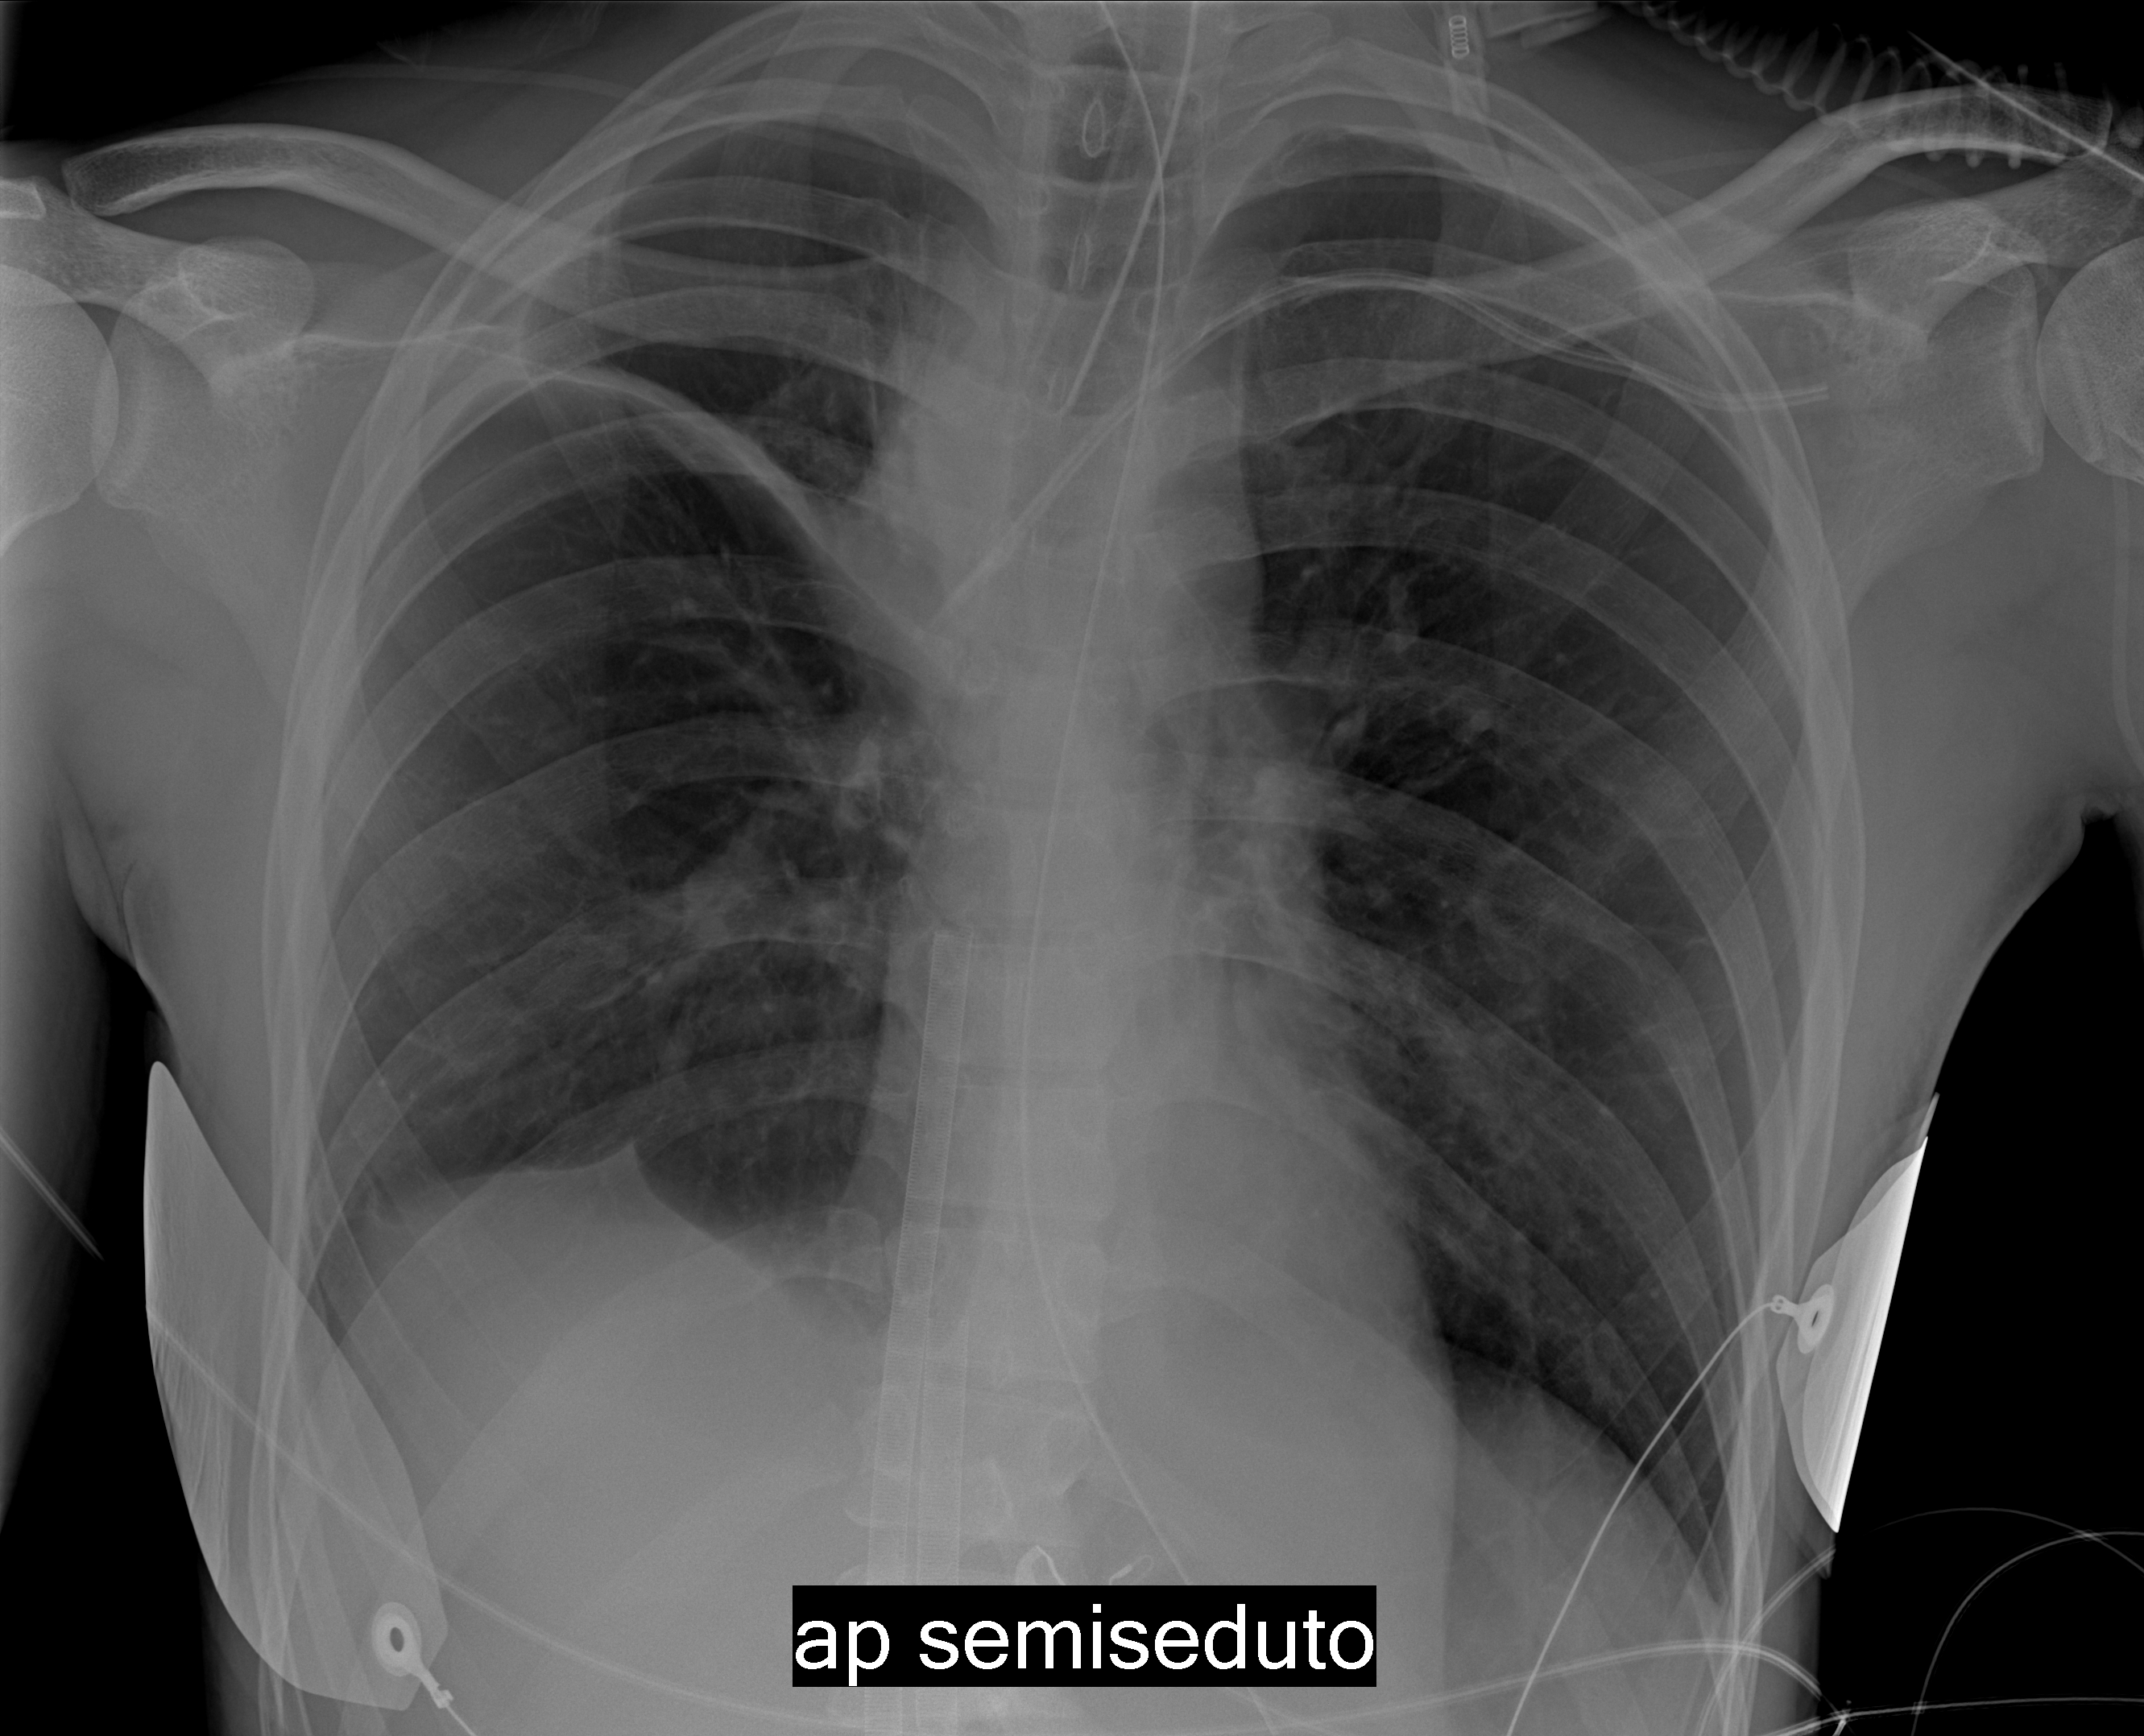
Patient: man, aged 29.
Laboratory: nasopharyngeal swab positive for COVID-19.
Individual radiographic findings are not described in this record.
This is a radiograph of the chest.
A radiological abnormality was recorded on review by radiologists.